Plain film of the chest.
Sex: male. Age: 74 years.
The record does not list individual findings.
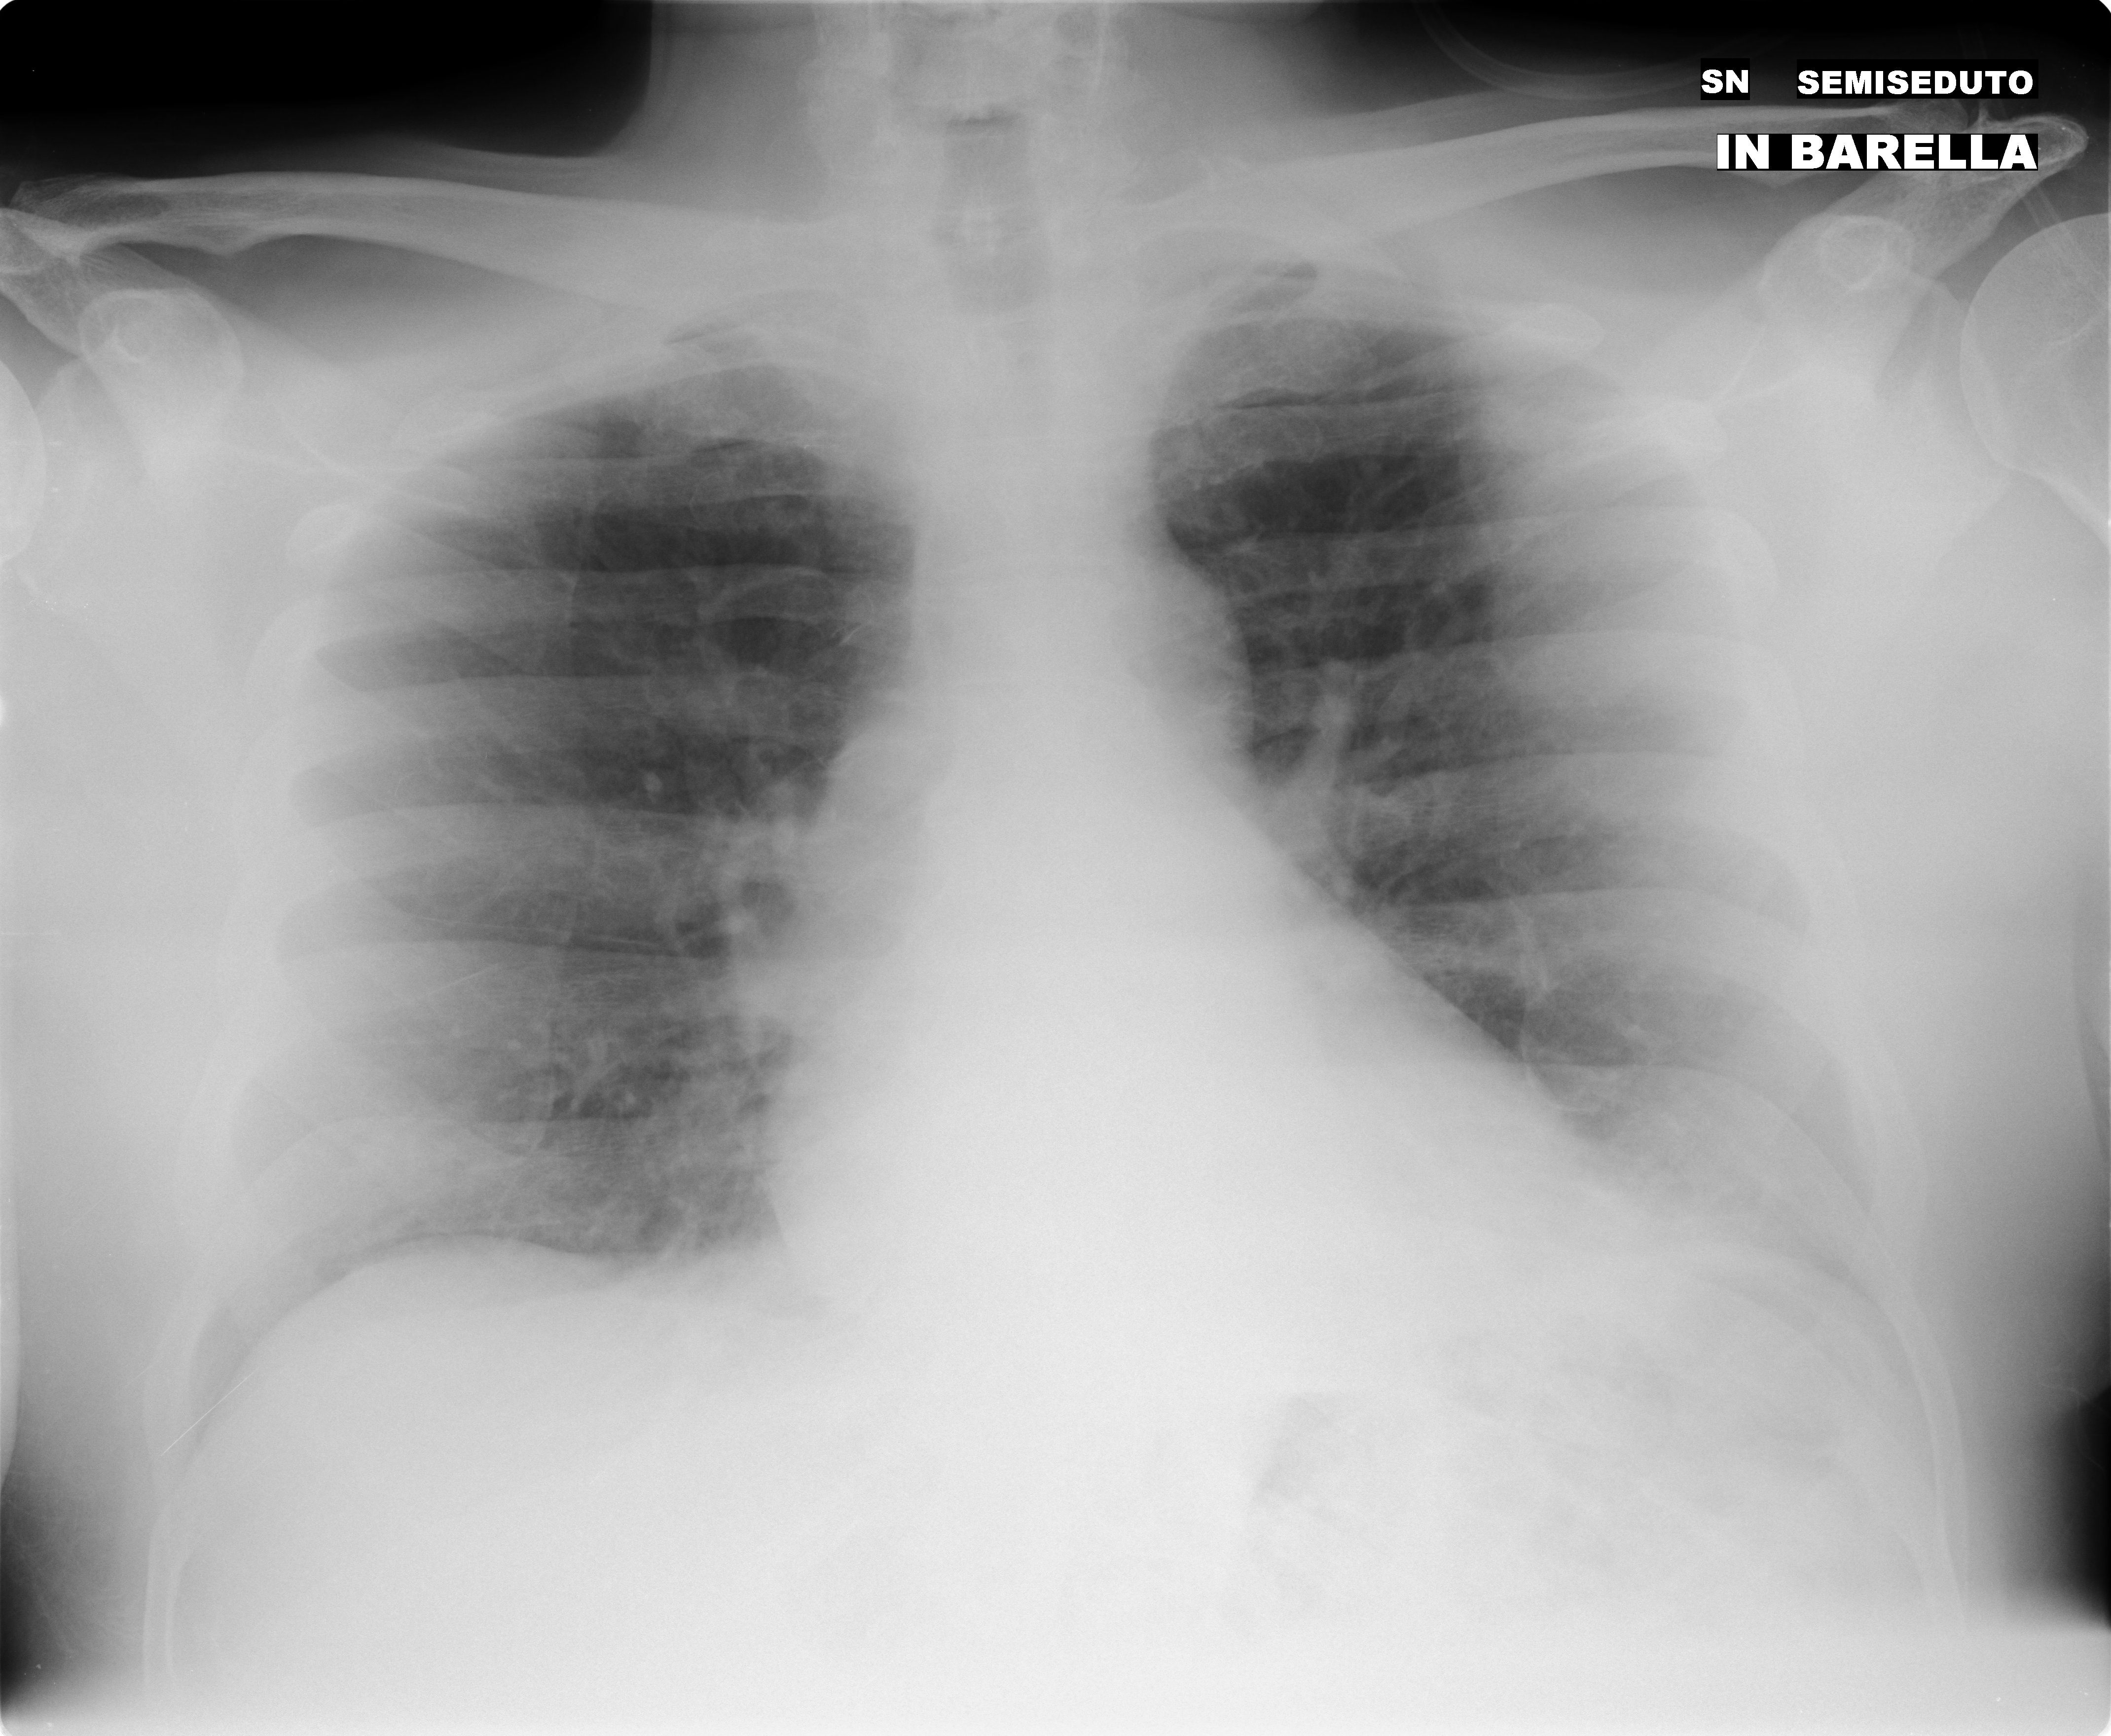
On radiologist review, at least one radiological finding was present.
The patient tested positive for COVID-19 on a nasopharyngeal swab.